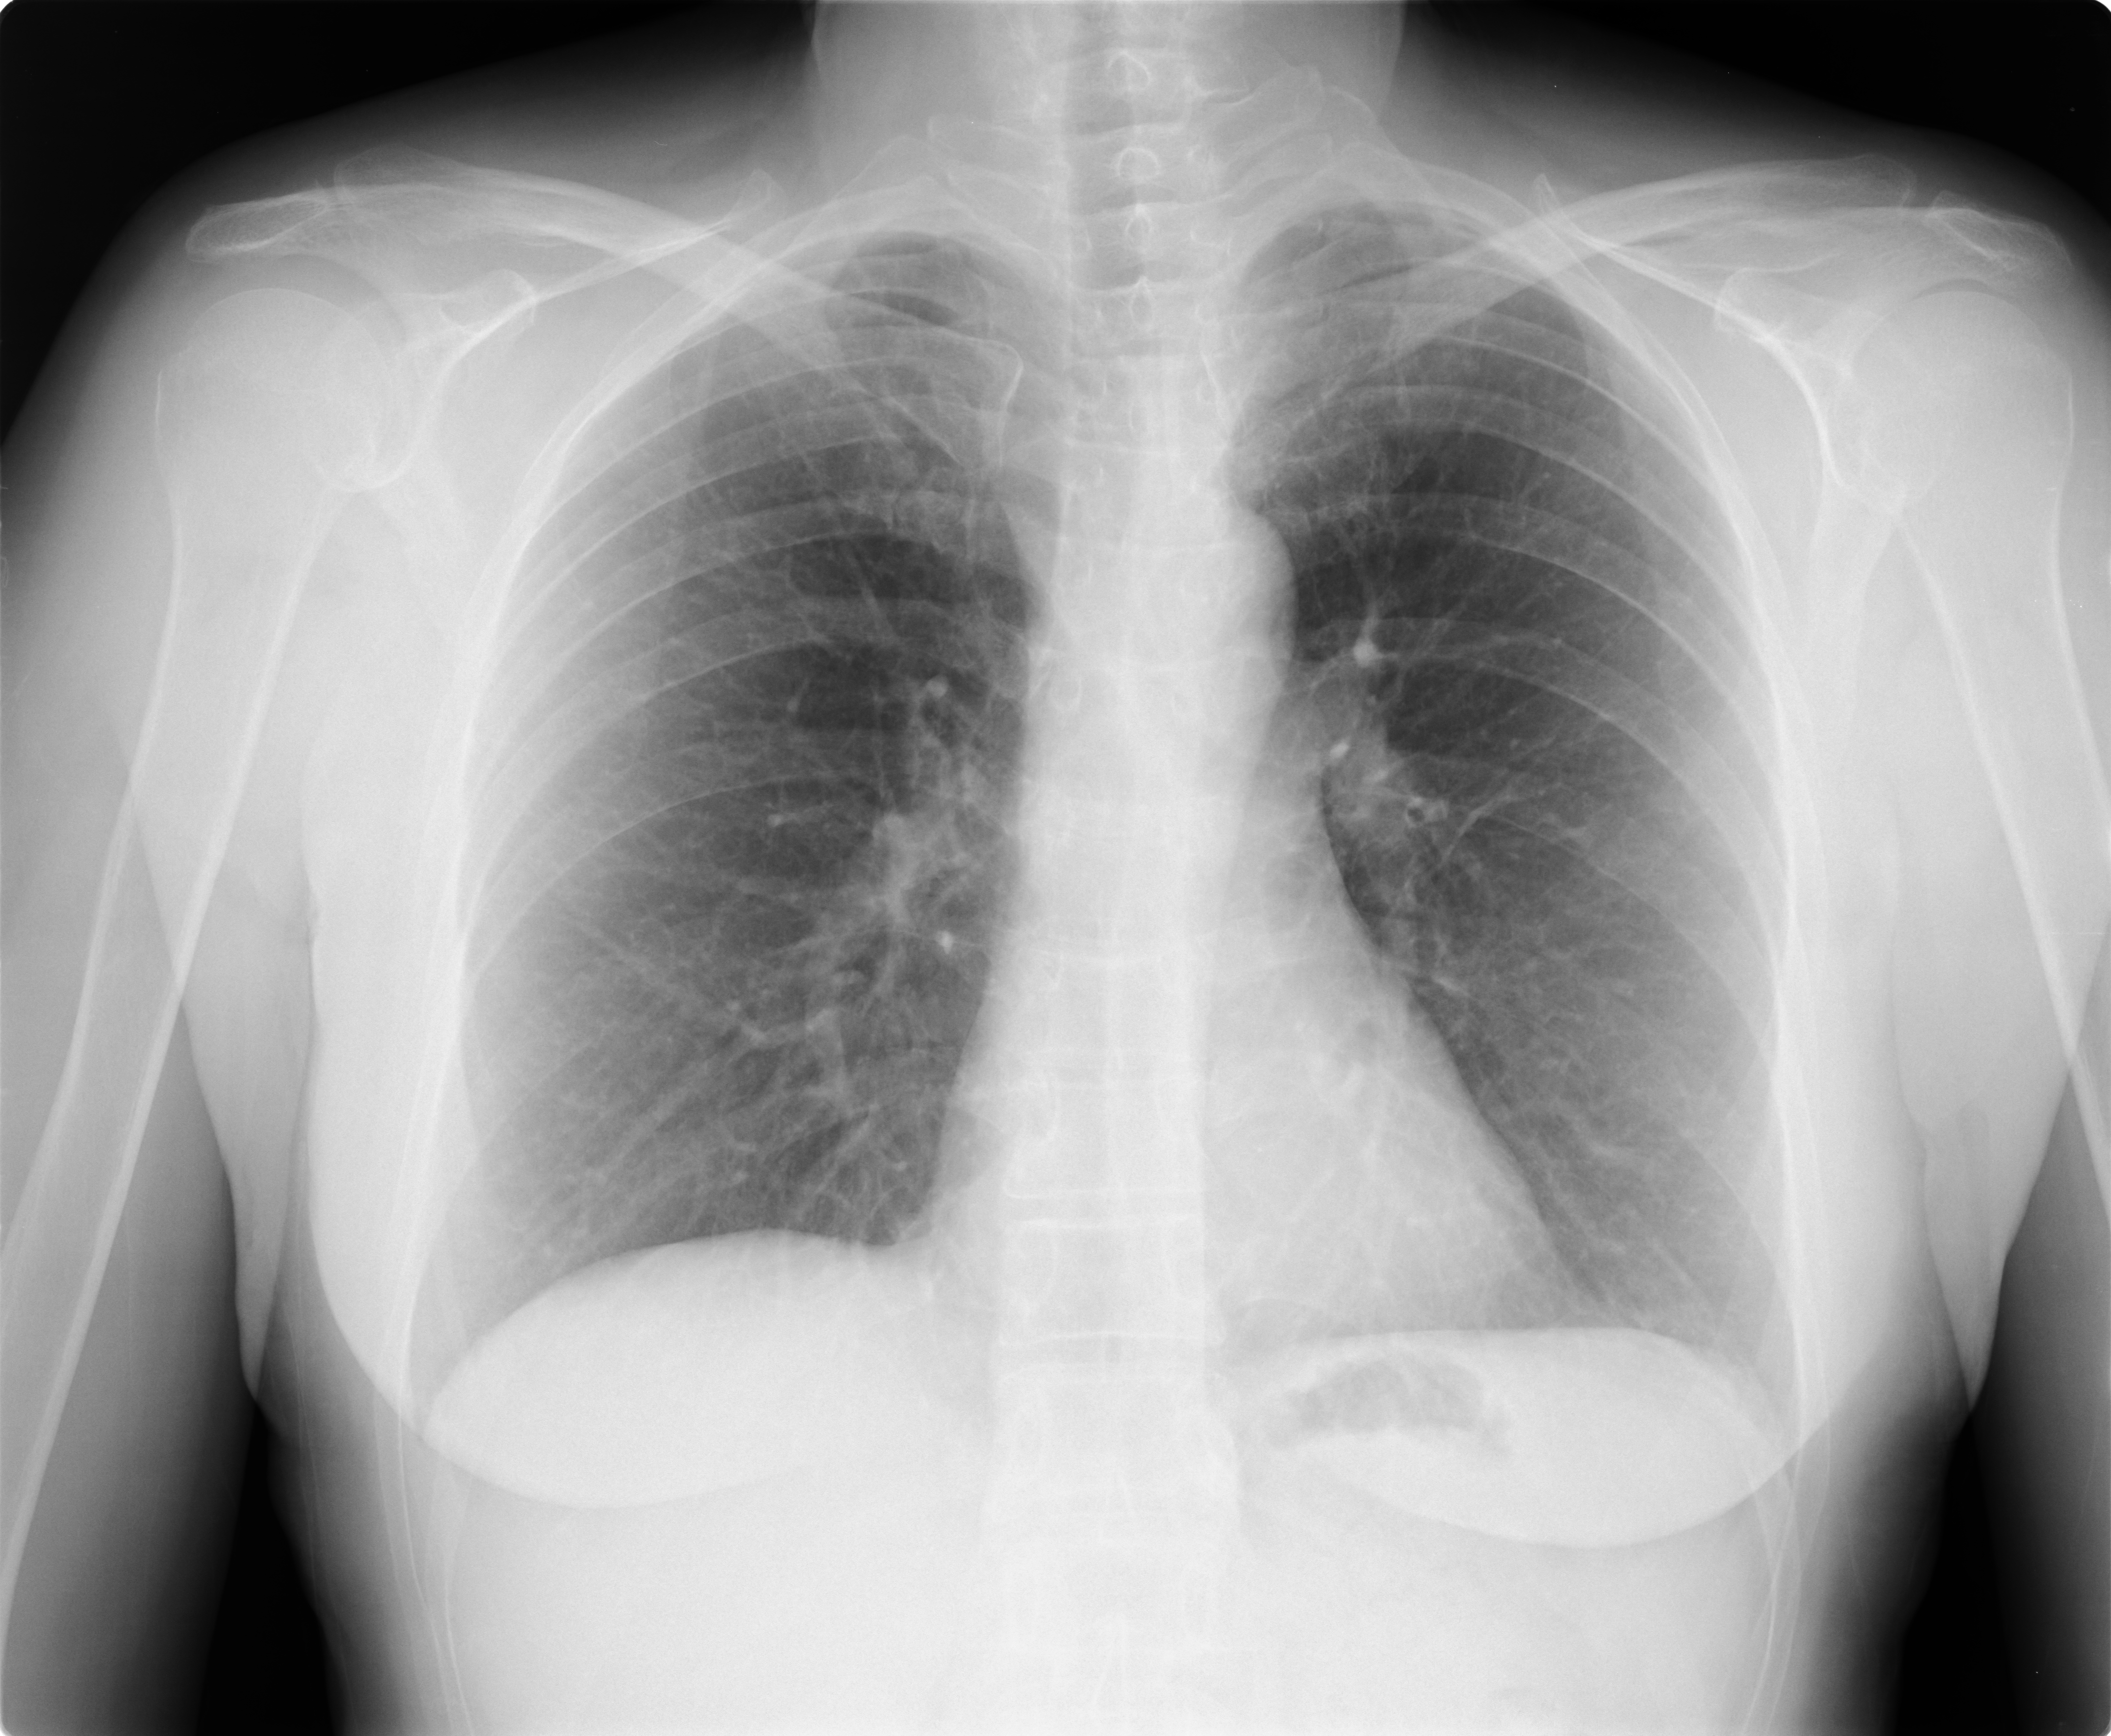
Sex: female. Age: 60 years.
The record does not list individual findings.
Chest X-ray (CXR).
Radiologists classed the examination as showing no apparent lung pathology.
The patient tested negative for COVID-19 on a nasopharyngeal swab.